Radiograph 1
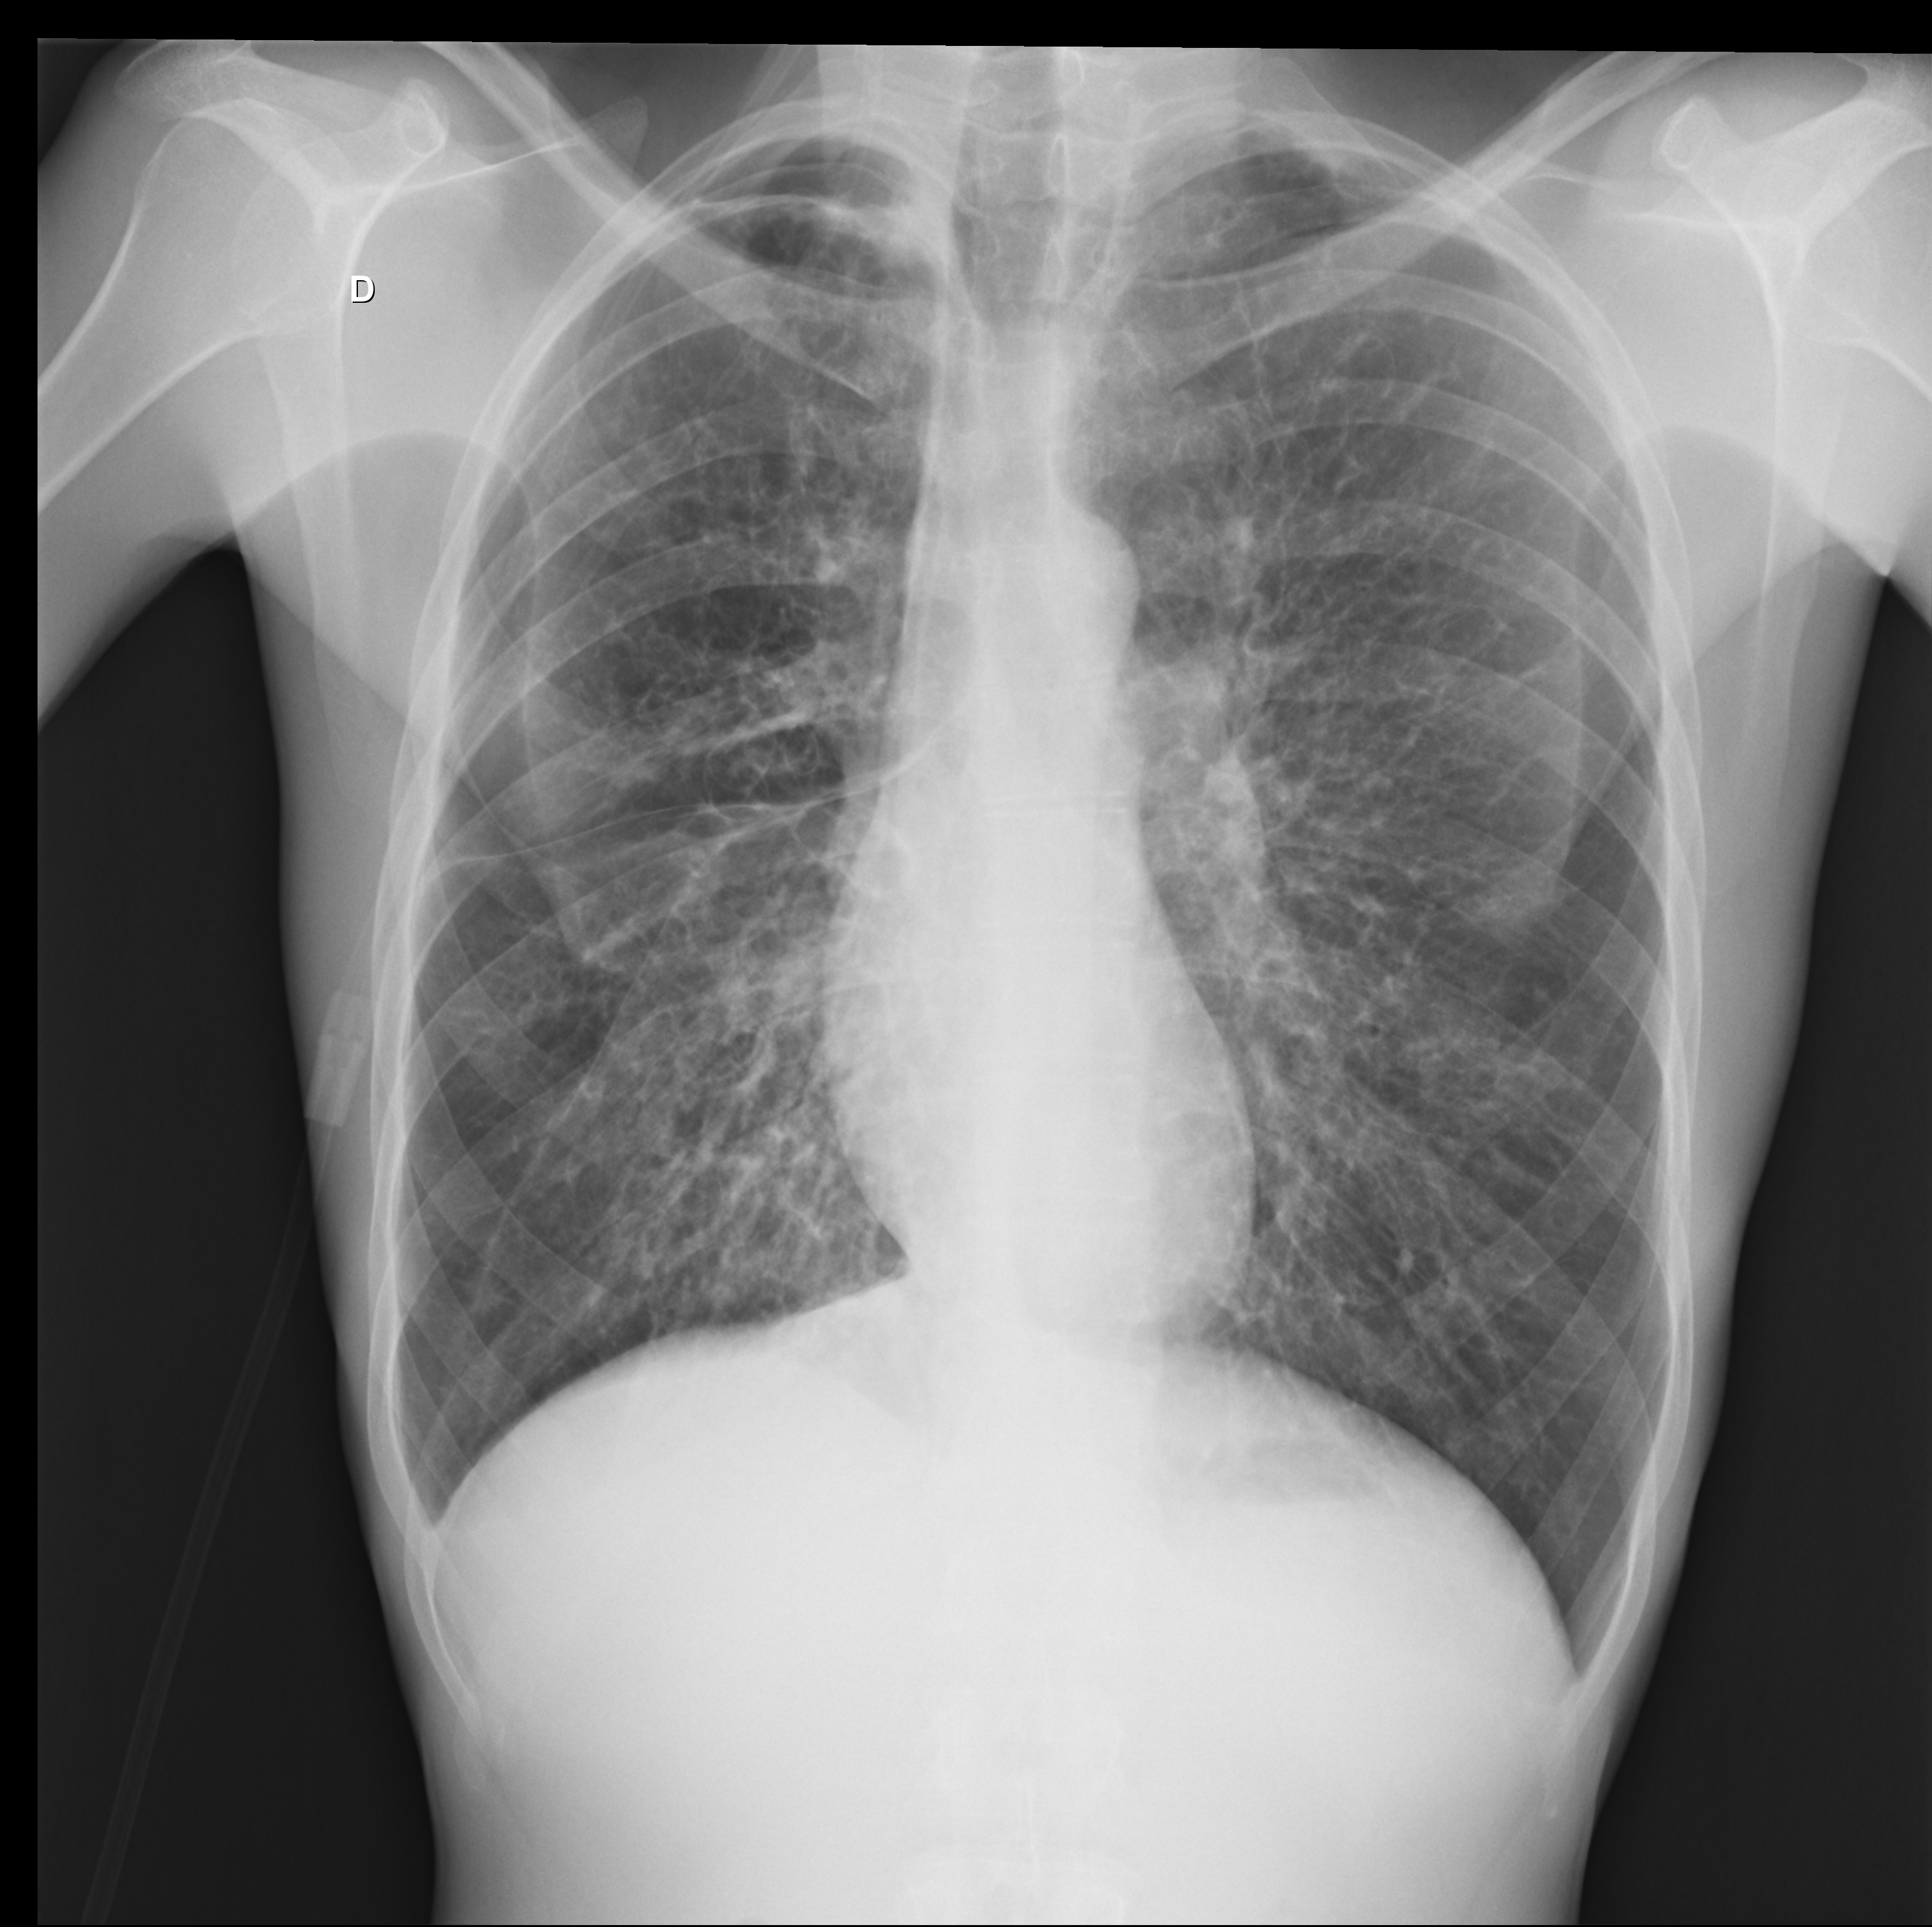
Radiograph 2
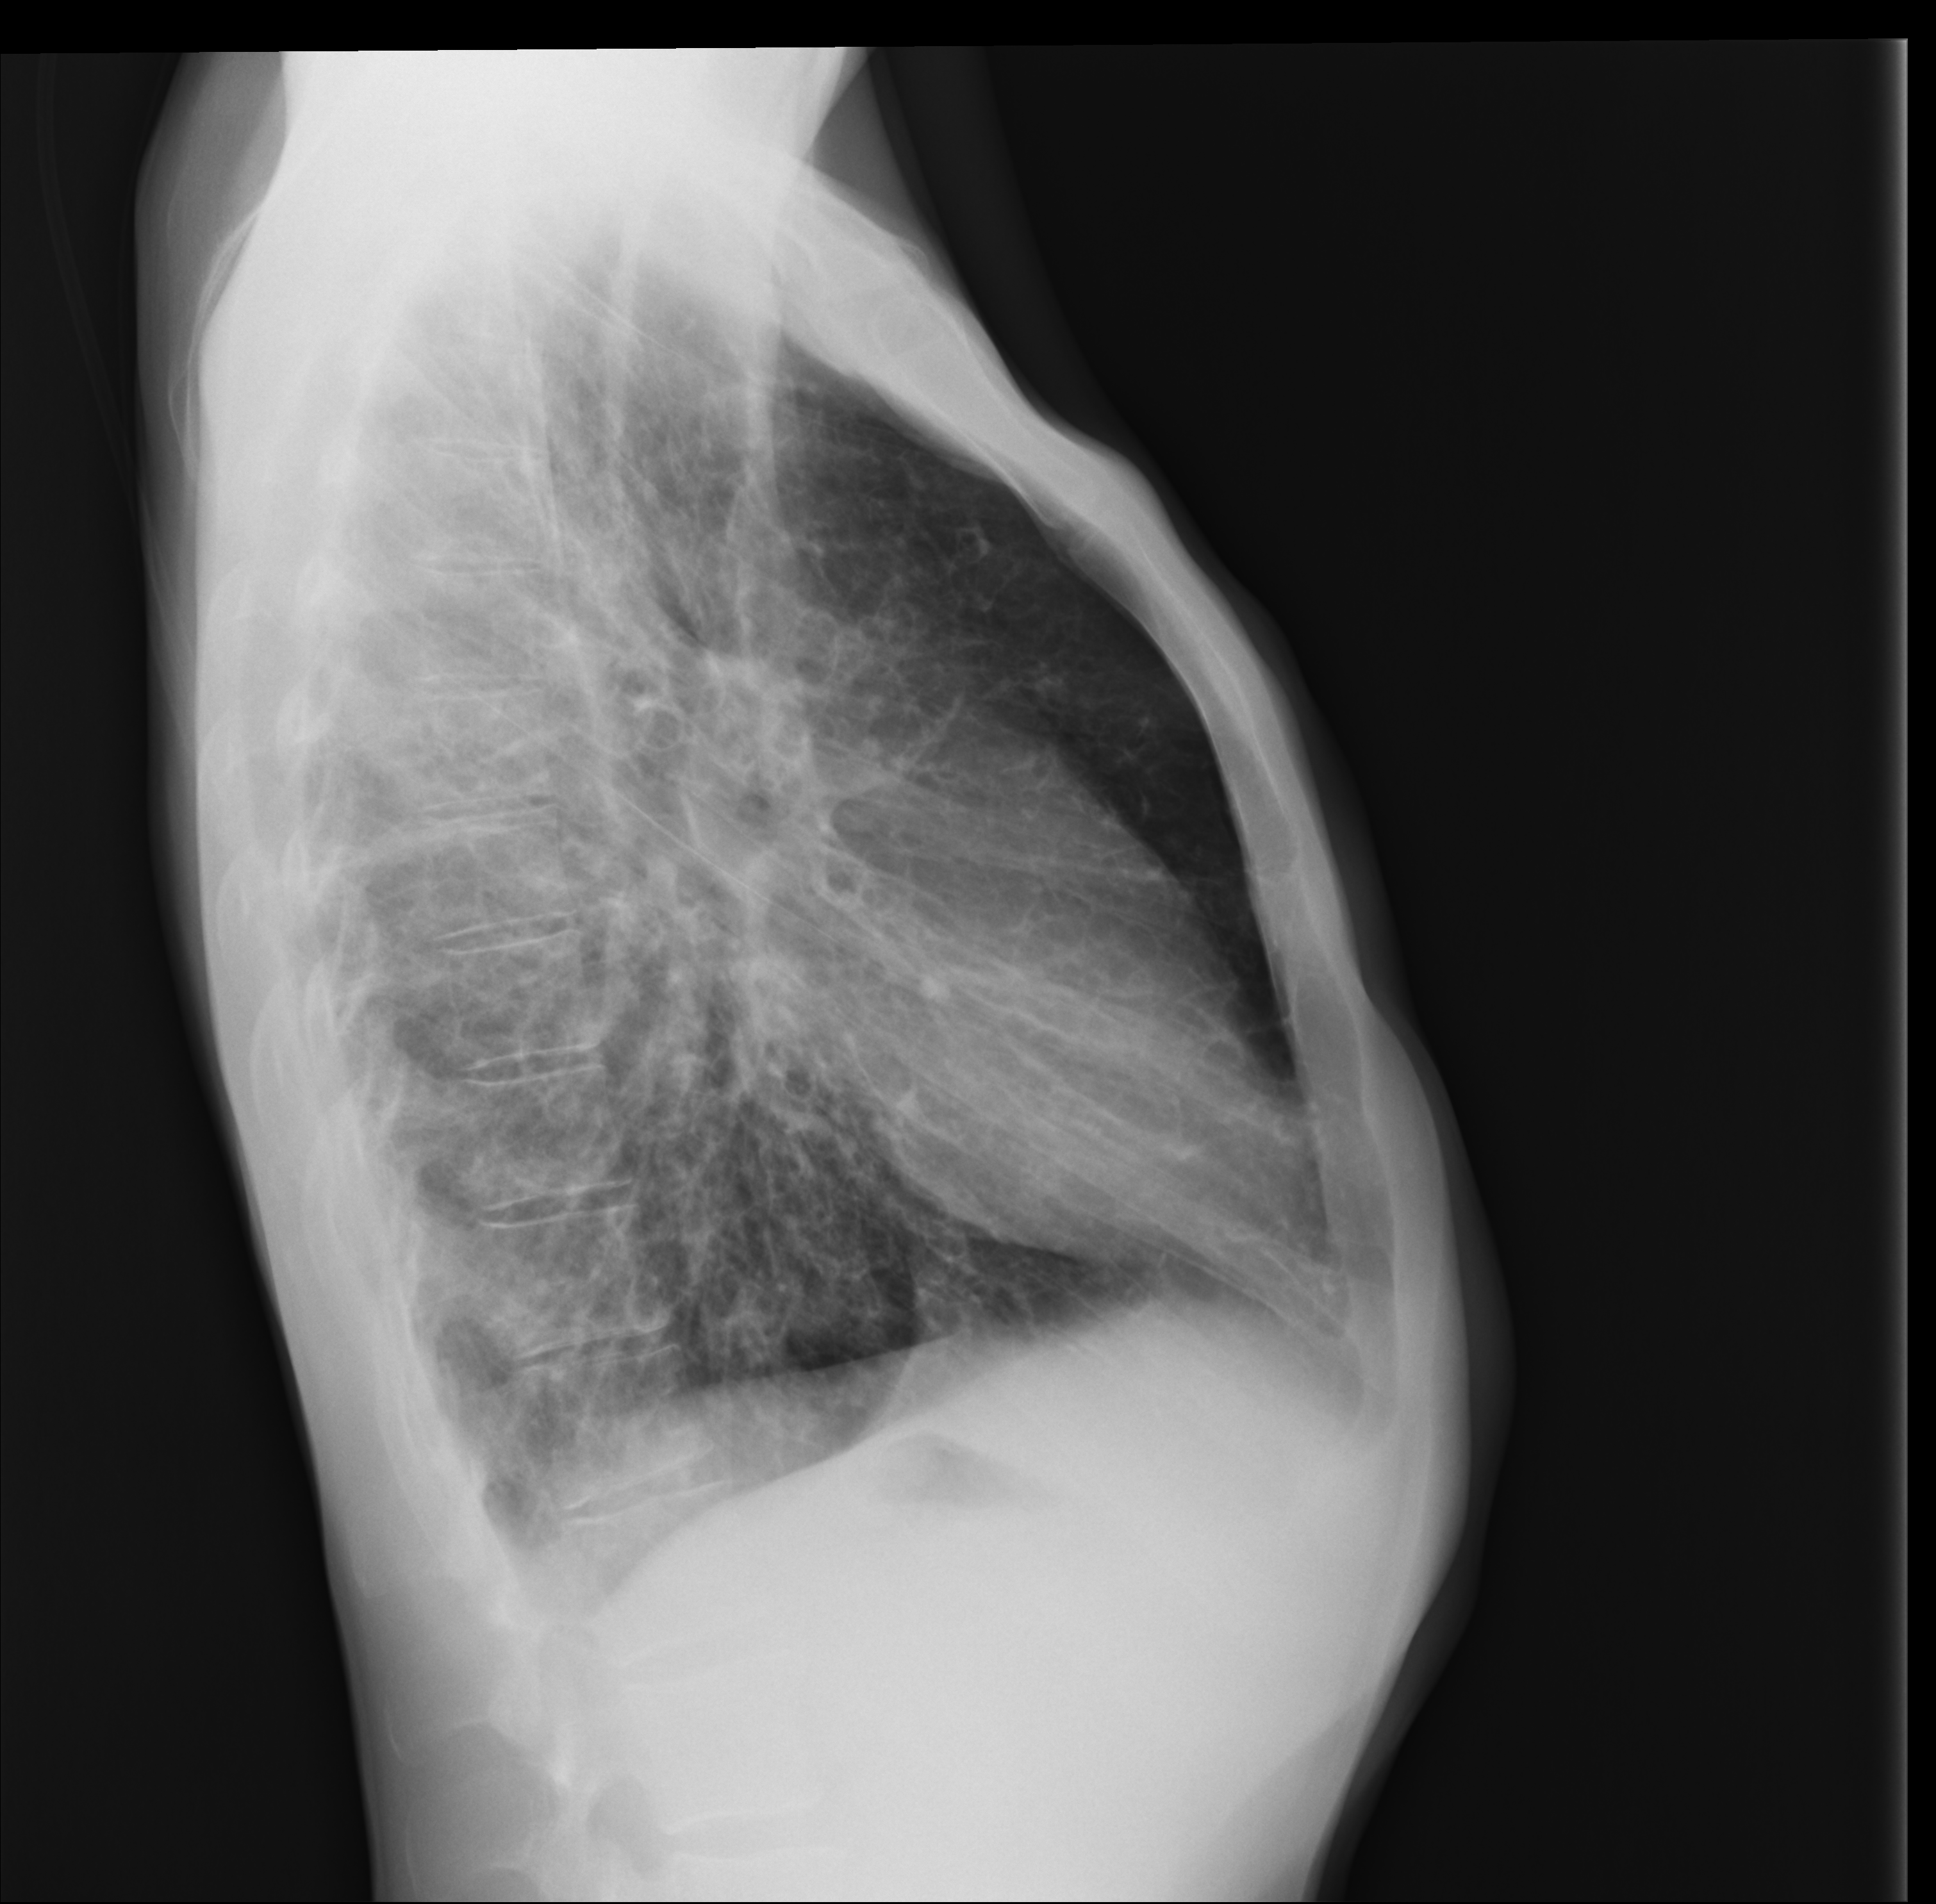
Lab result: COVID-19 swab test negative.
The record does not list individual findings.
{
  "exam": "chest X-ray",
  "projection": "PA (Radiograph 1), lateral (Radiograph 2)",
  "recorded_assessment": "abnormal (finding recorded)"
}